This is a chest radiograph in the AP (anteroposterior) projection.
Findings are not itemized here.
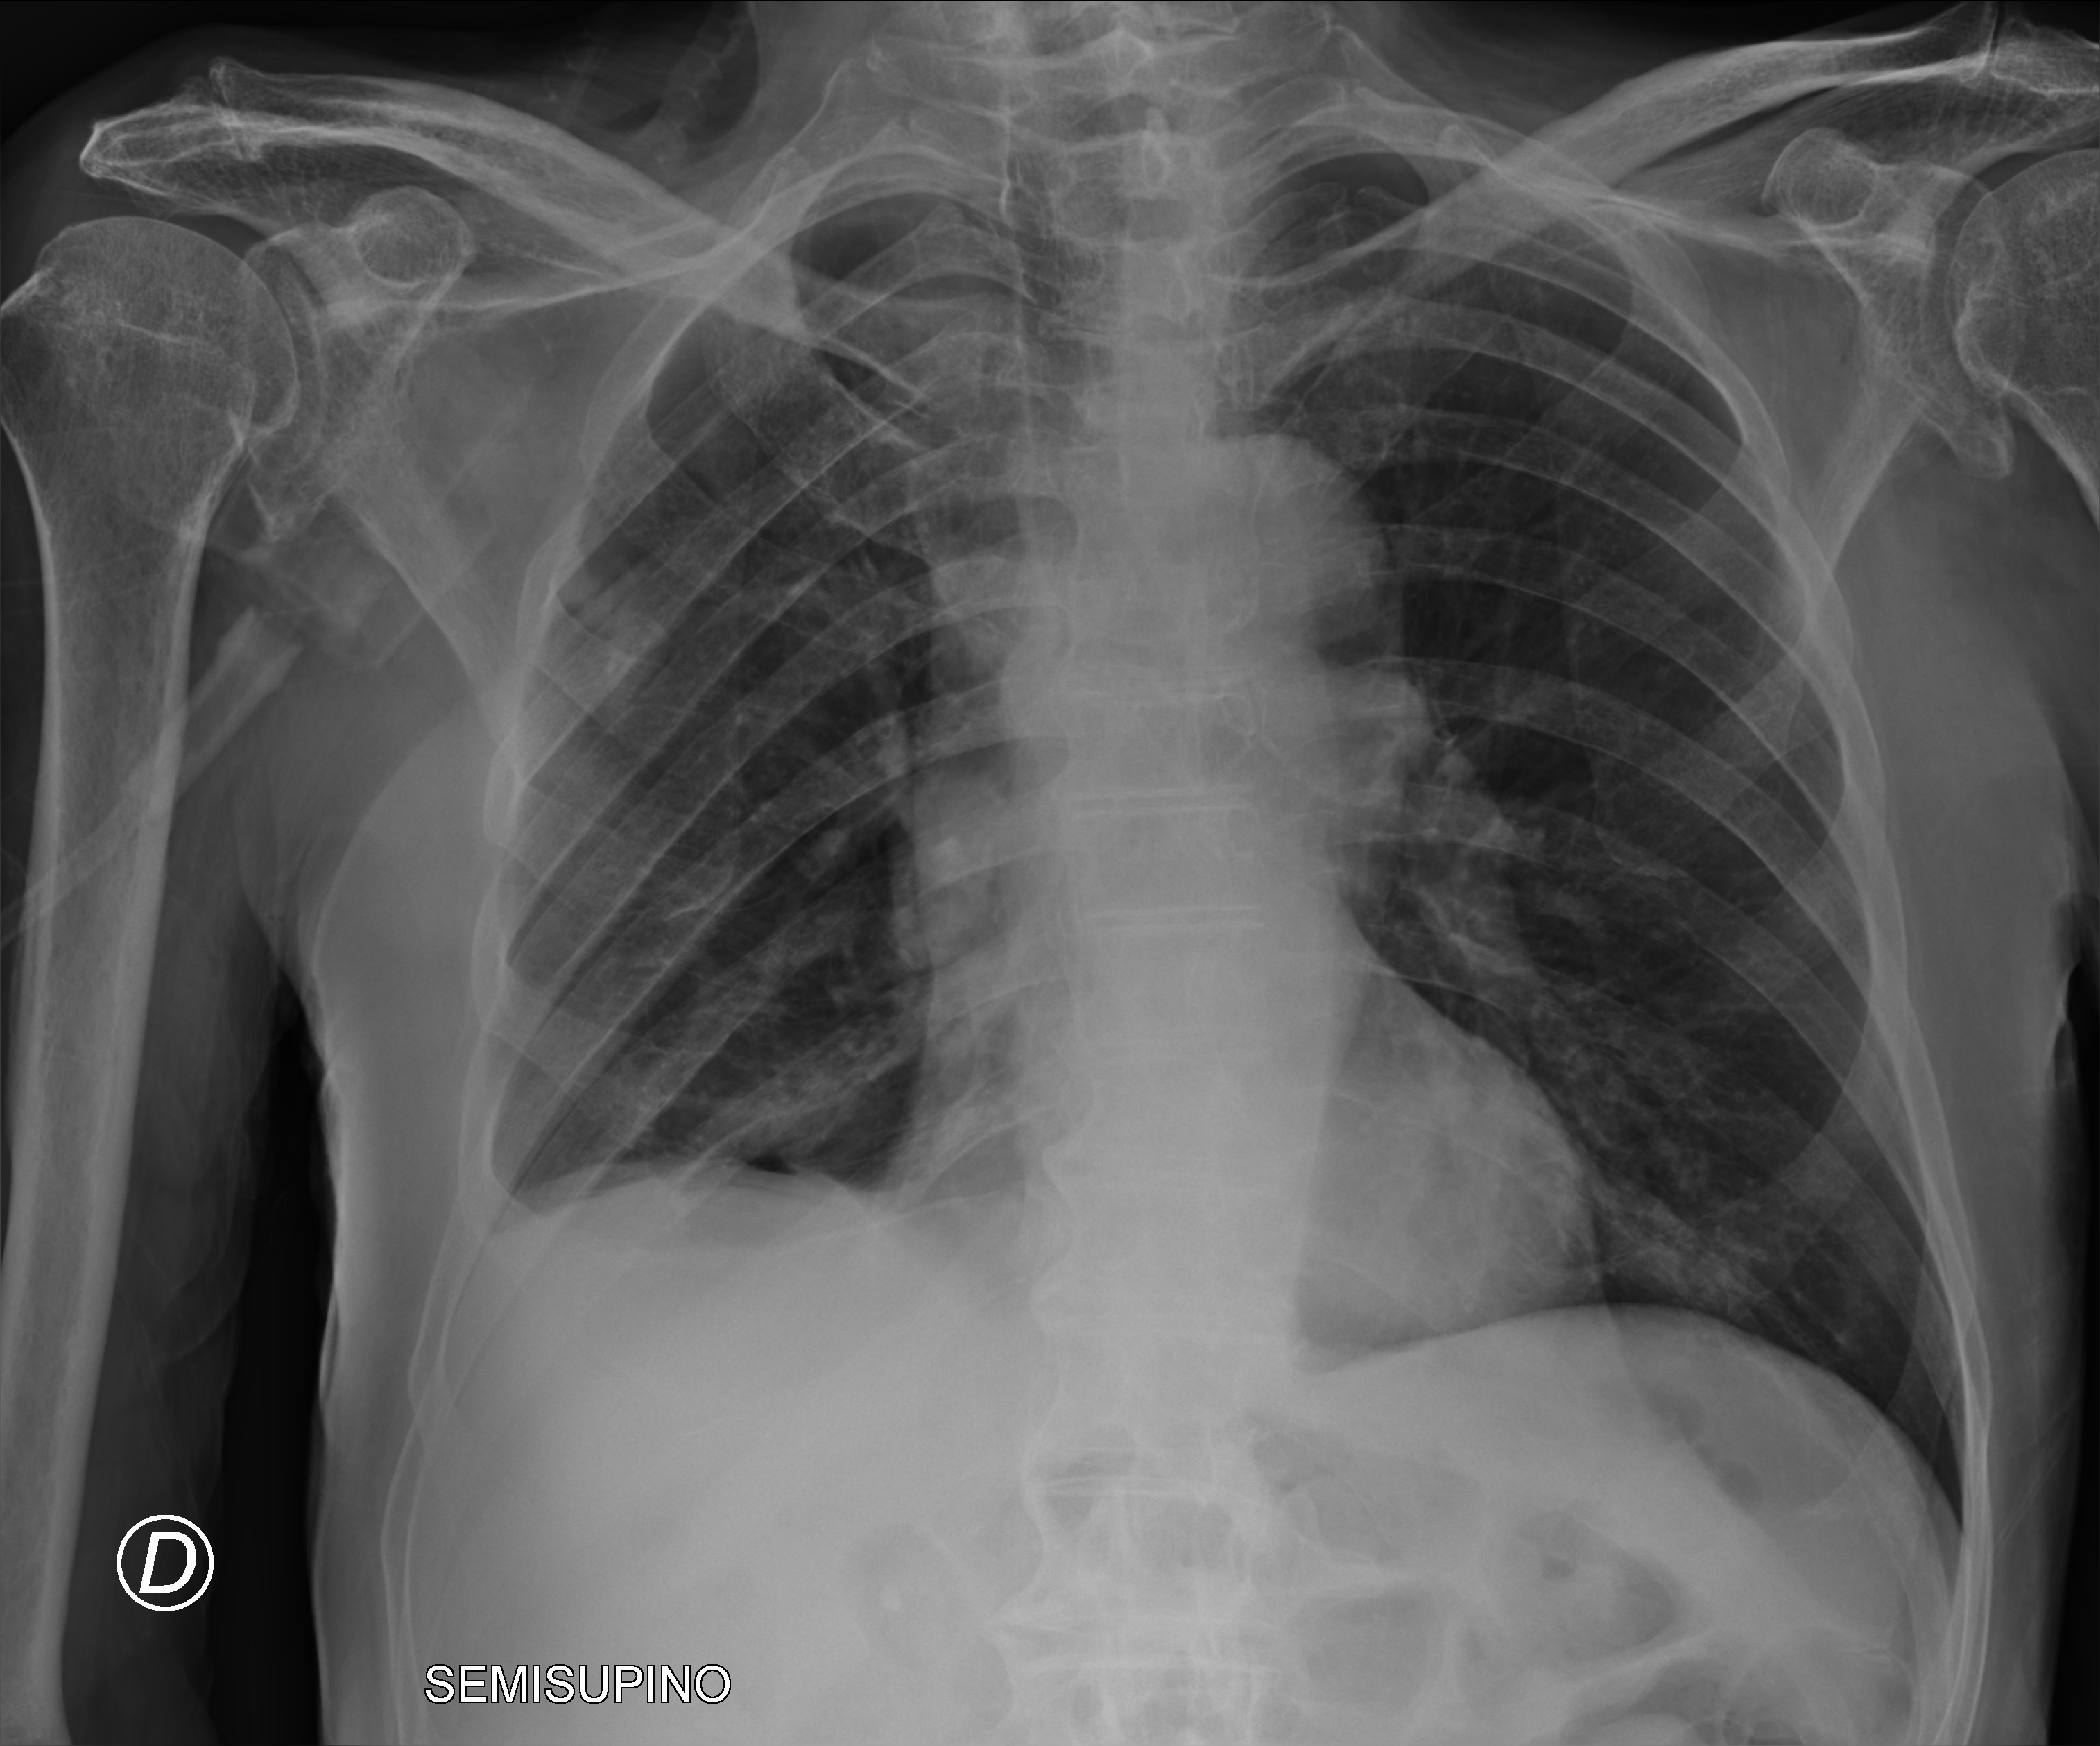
A nasopharyngeal swab did not detect SARS-CoV-2 in this patient.
The examination was labelled abnormal.